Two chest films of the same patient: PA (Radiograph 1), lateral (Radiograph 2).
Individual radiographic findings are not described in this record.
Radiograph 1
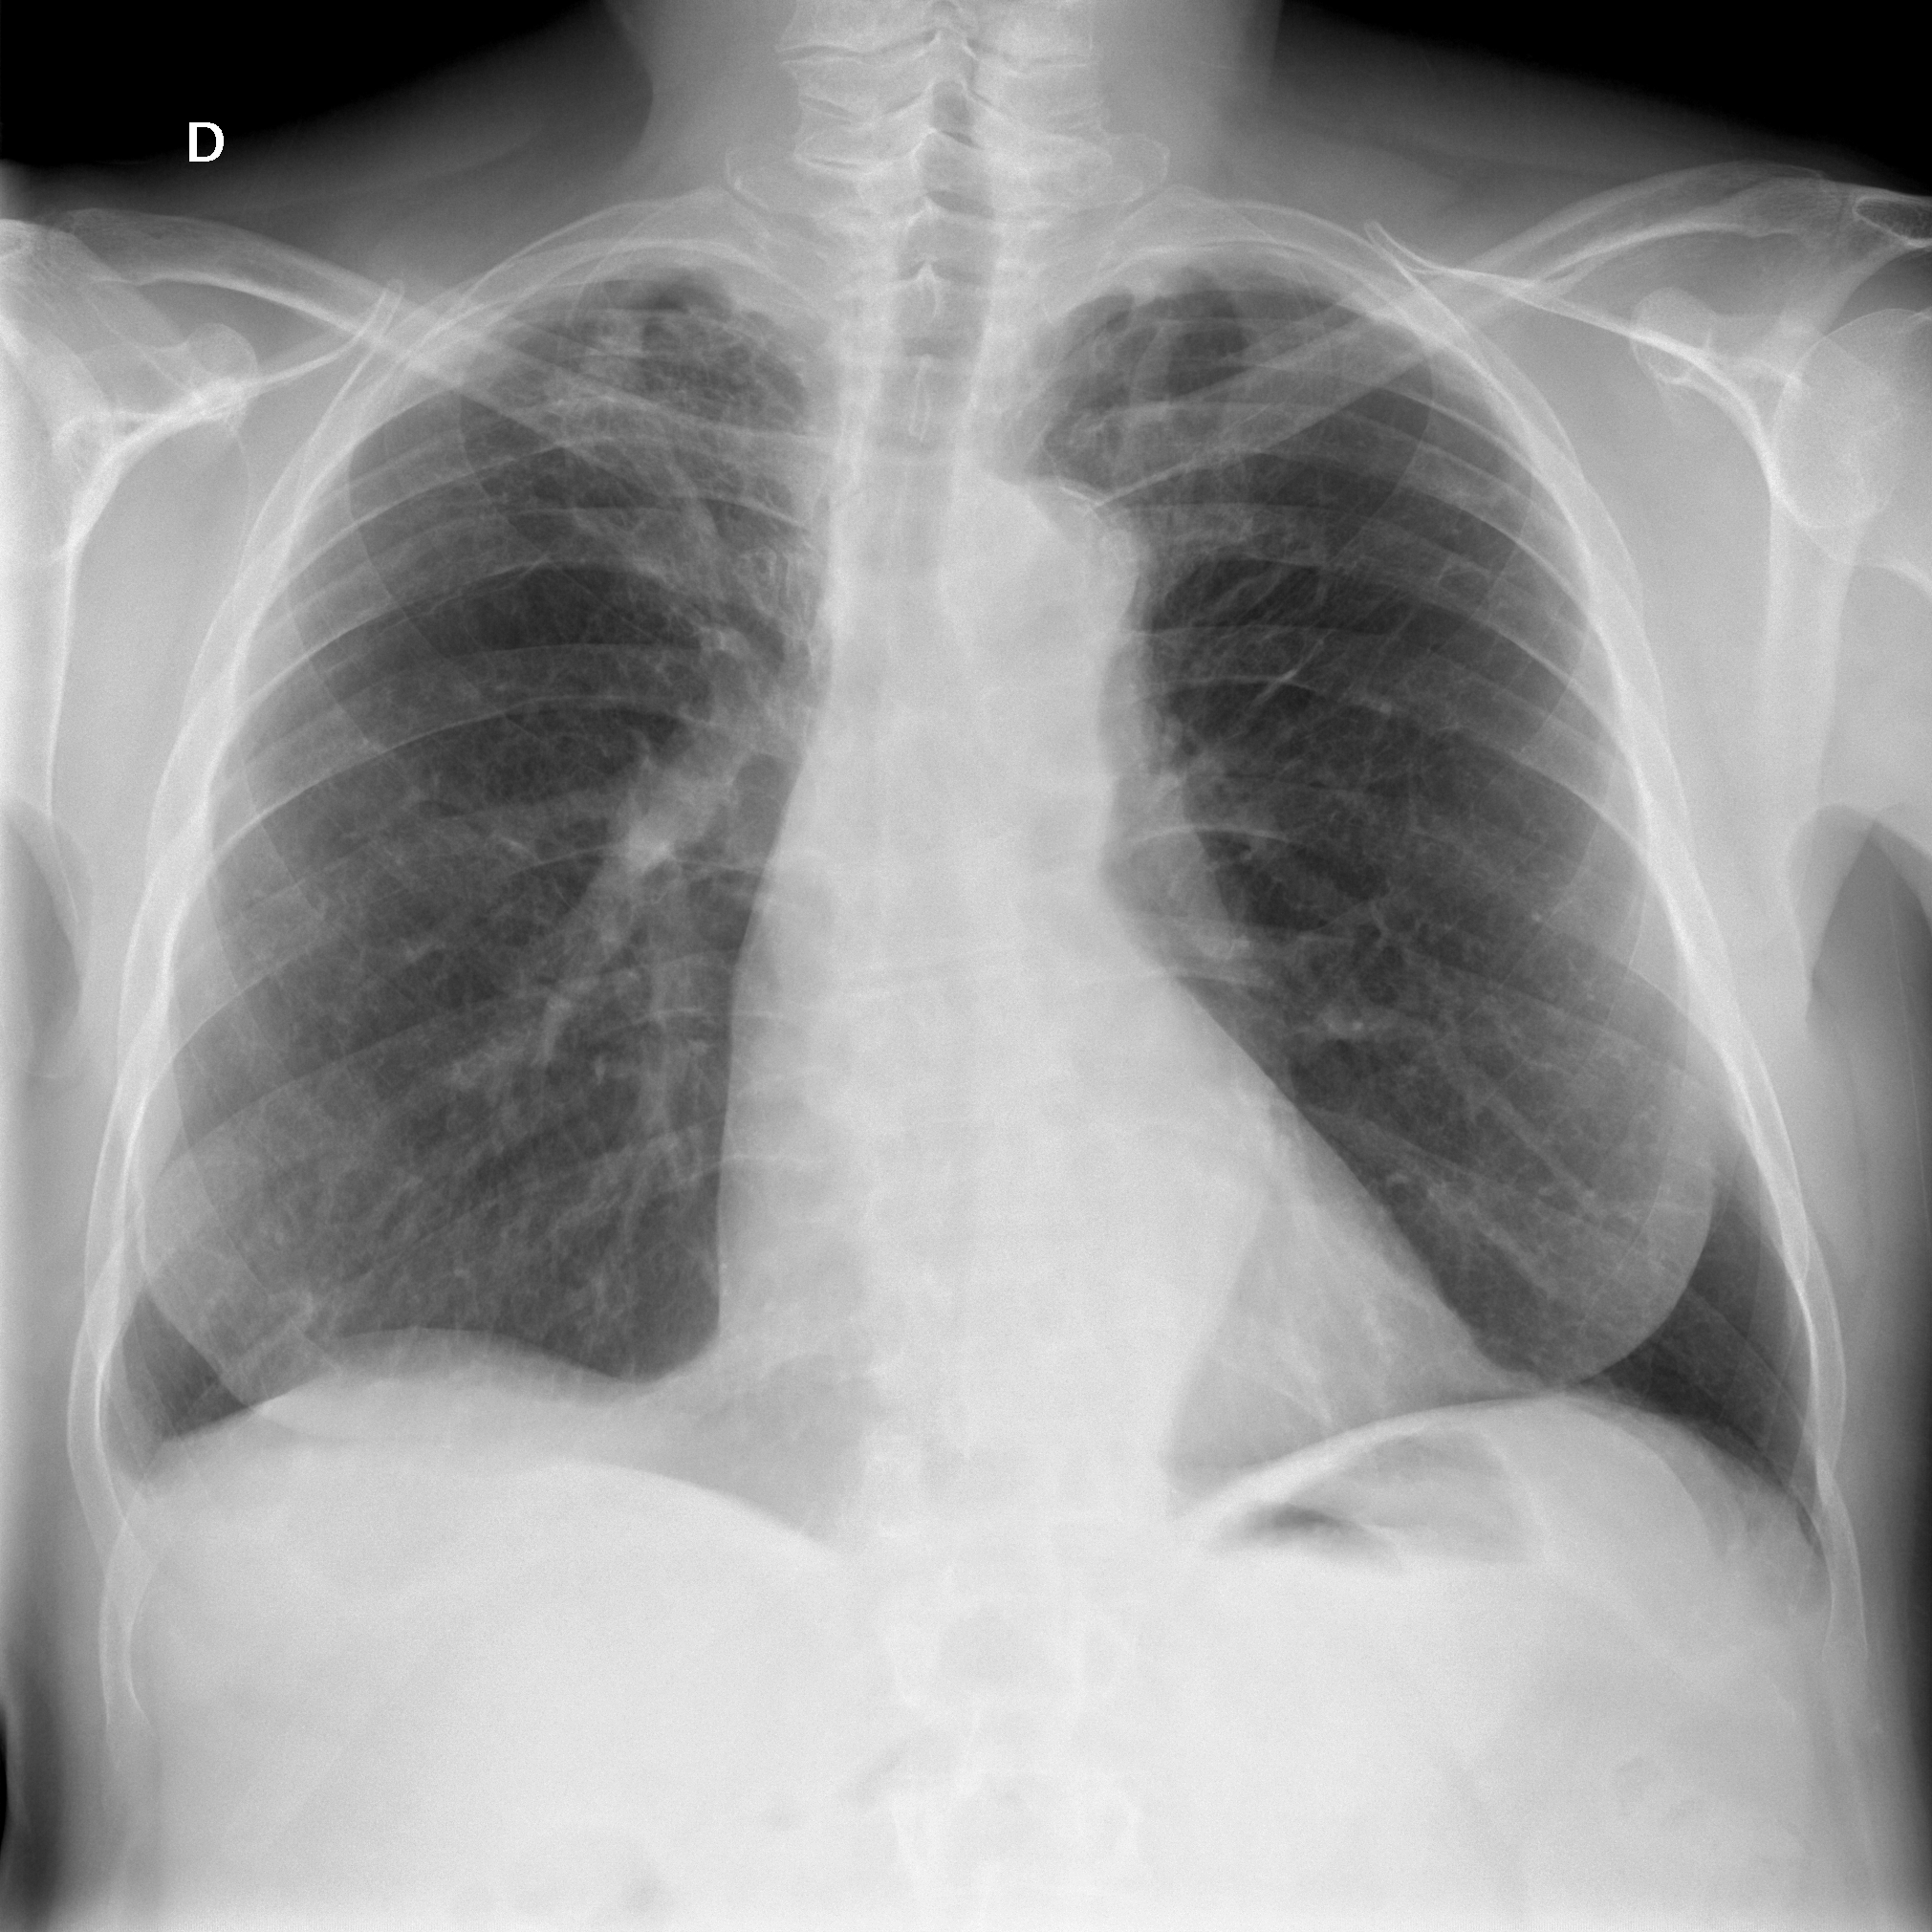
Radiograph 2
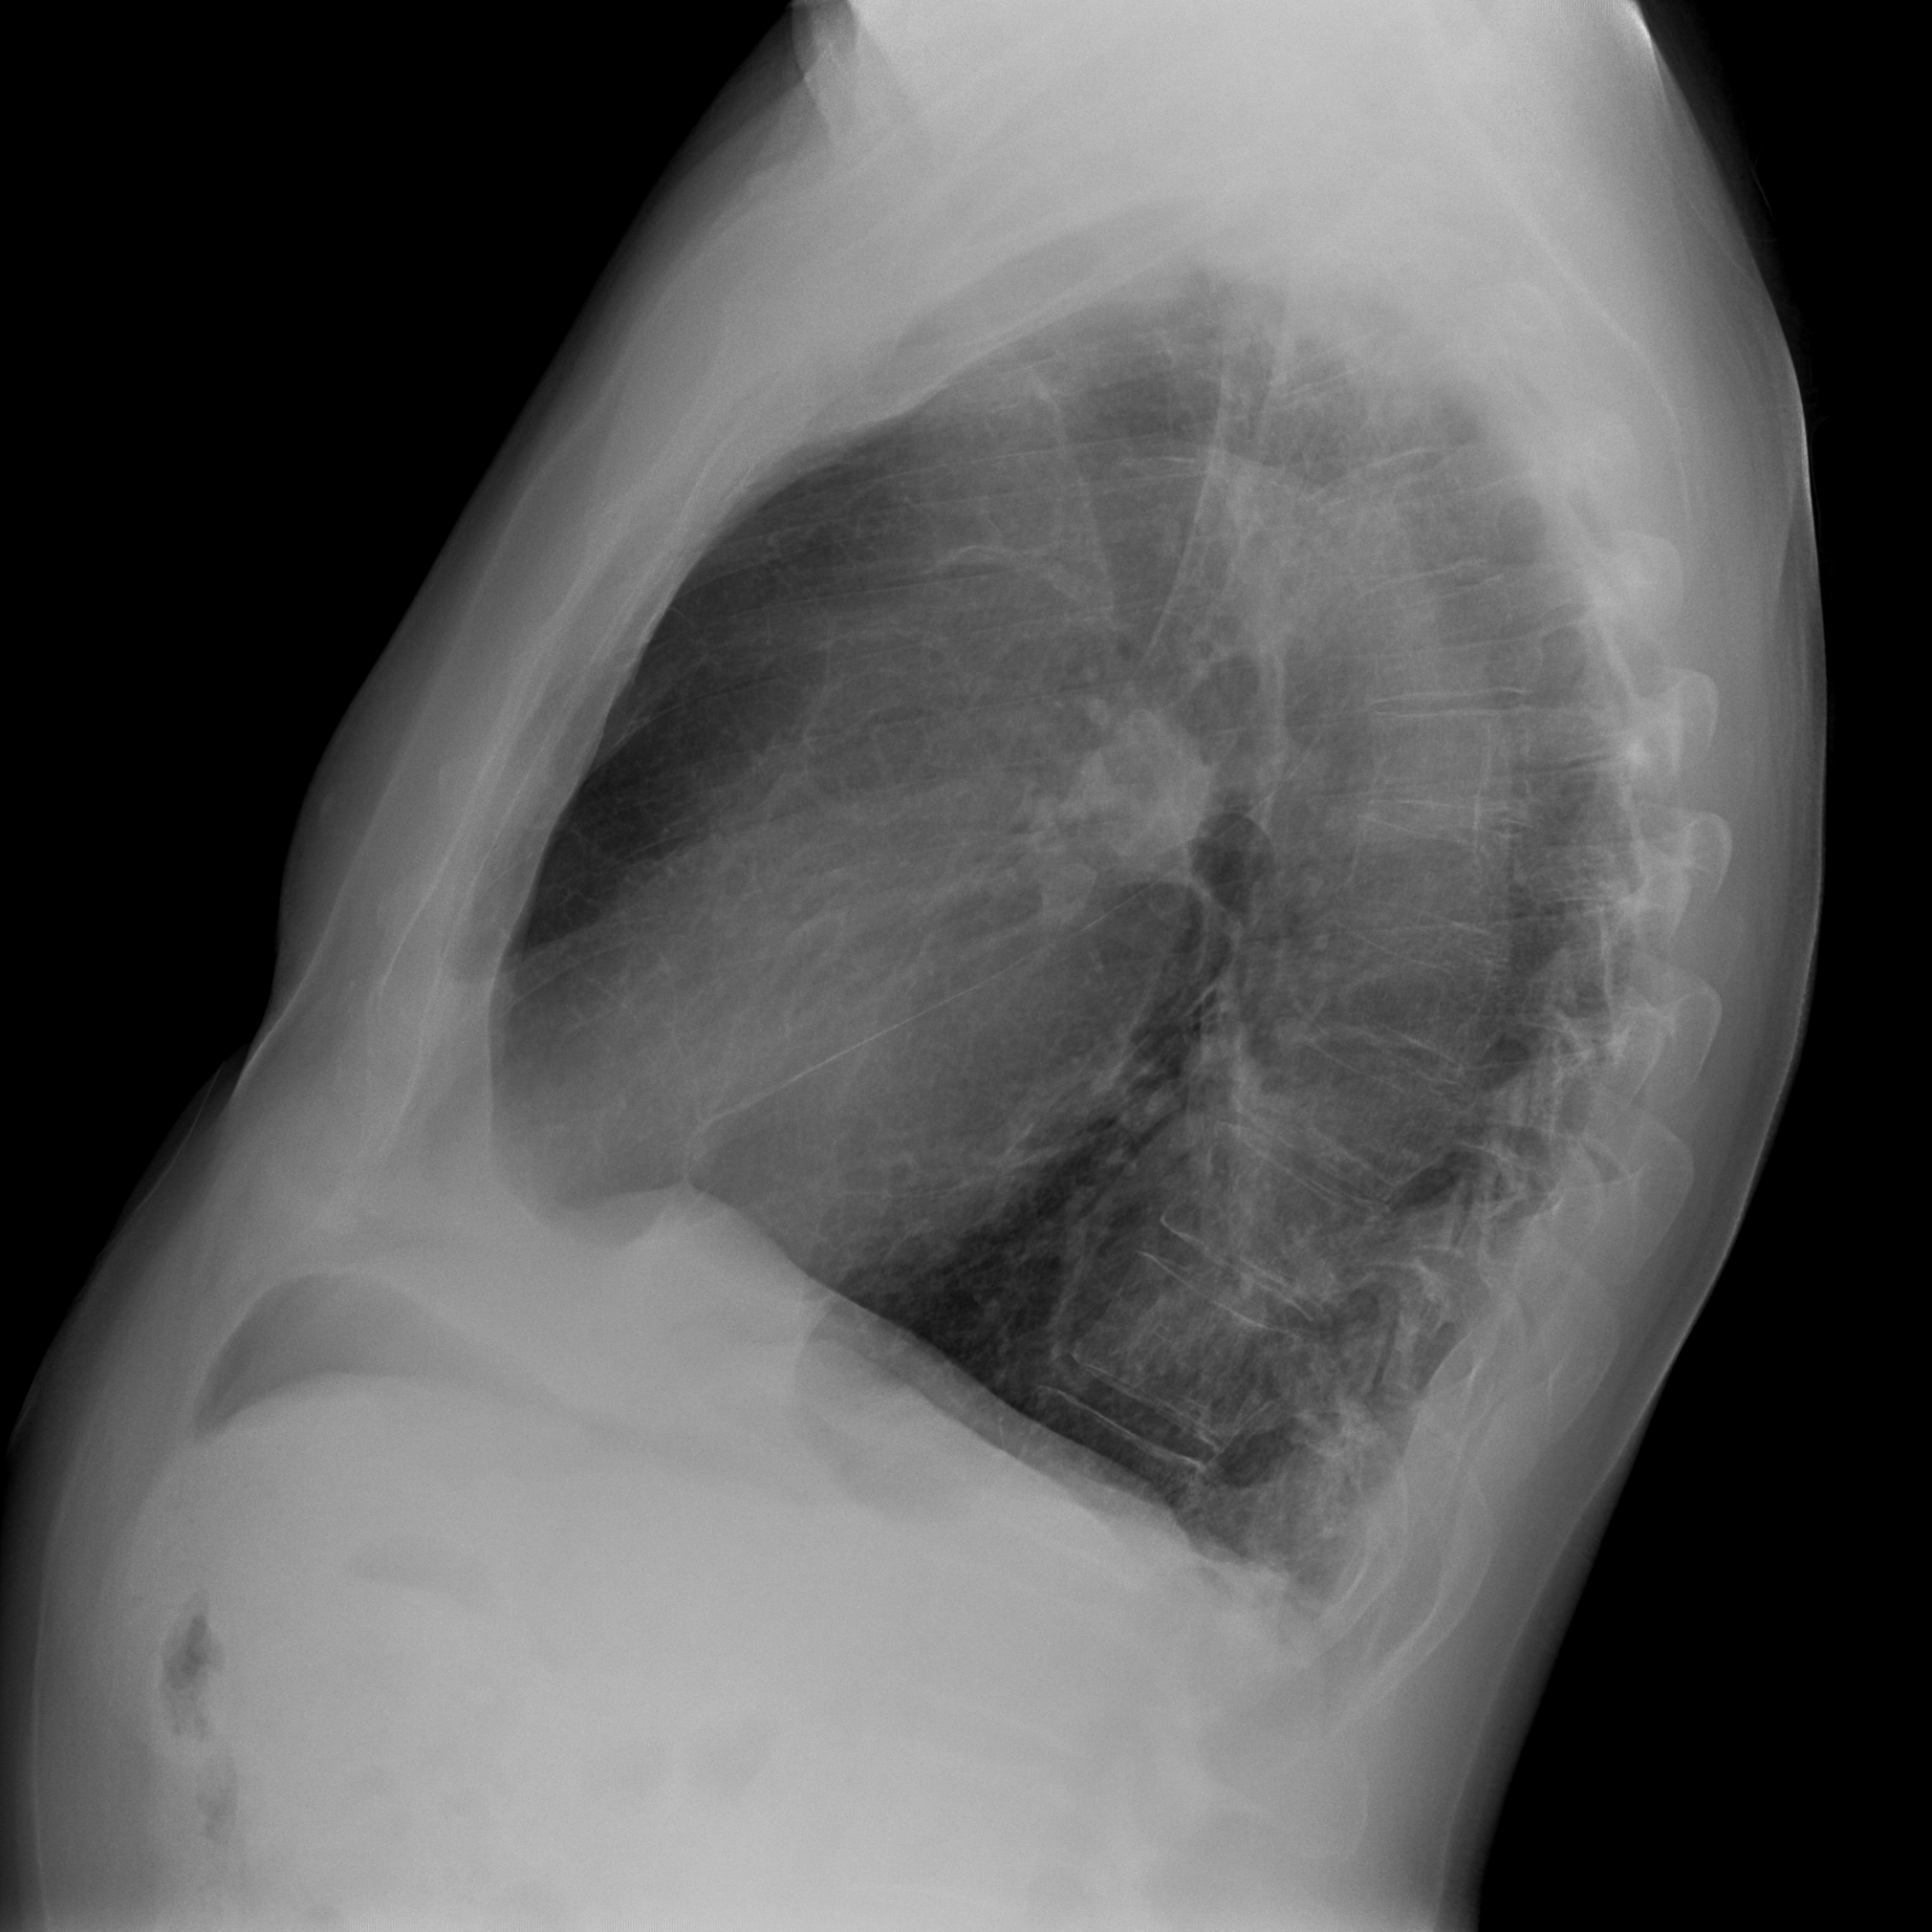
A nasopharyngeal swab did not detect SARS-CoV-2 in this patient.
An abnormal finding was recorded.